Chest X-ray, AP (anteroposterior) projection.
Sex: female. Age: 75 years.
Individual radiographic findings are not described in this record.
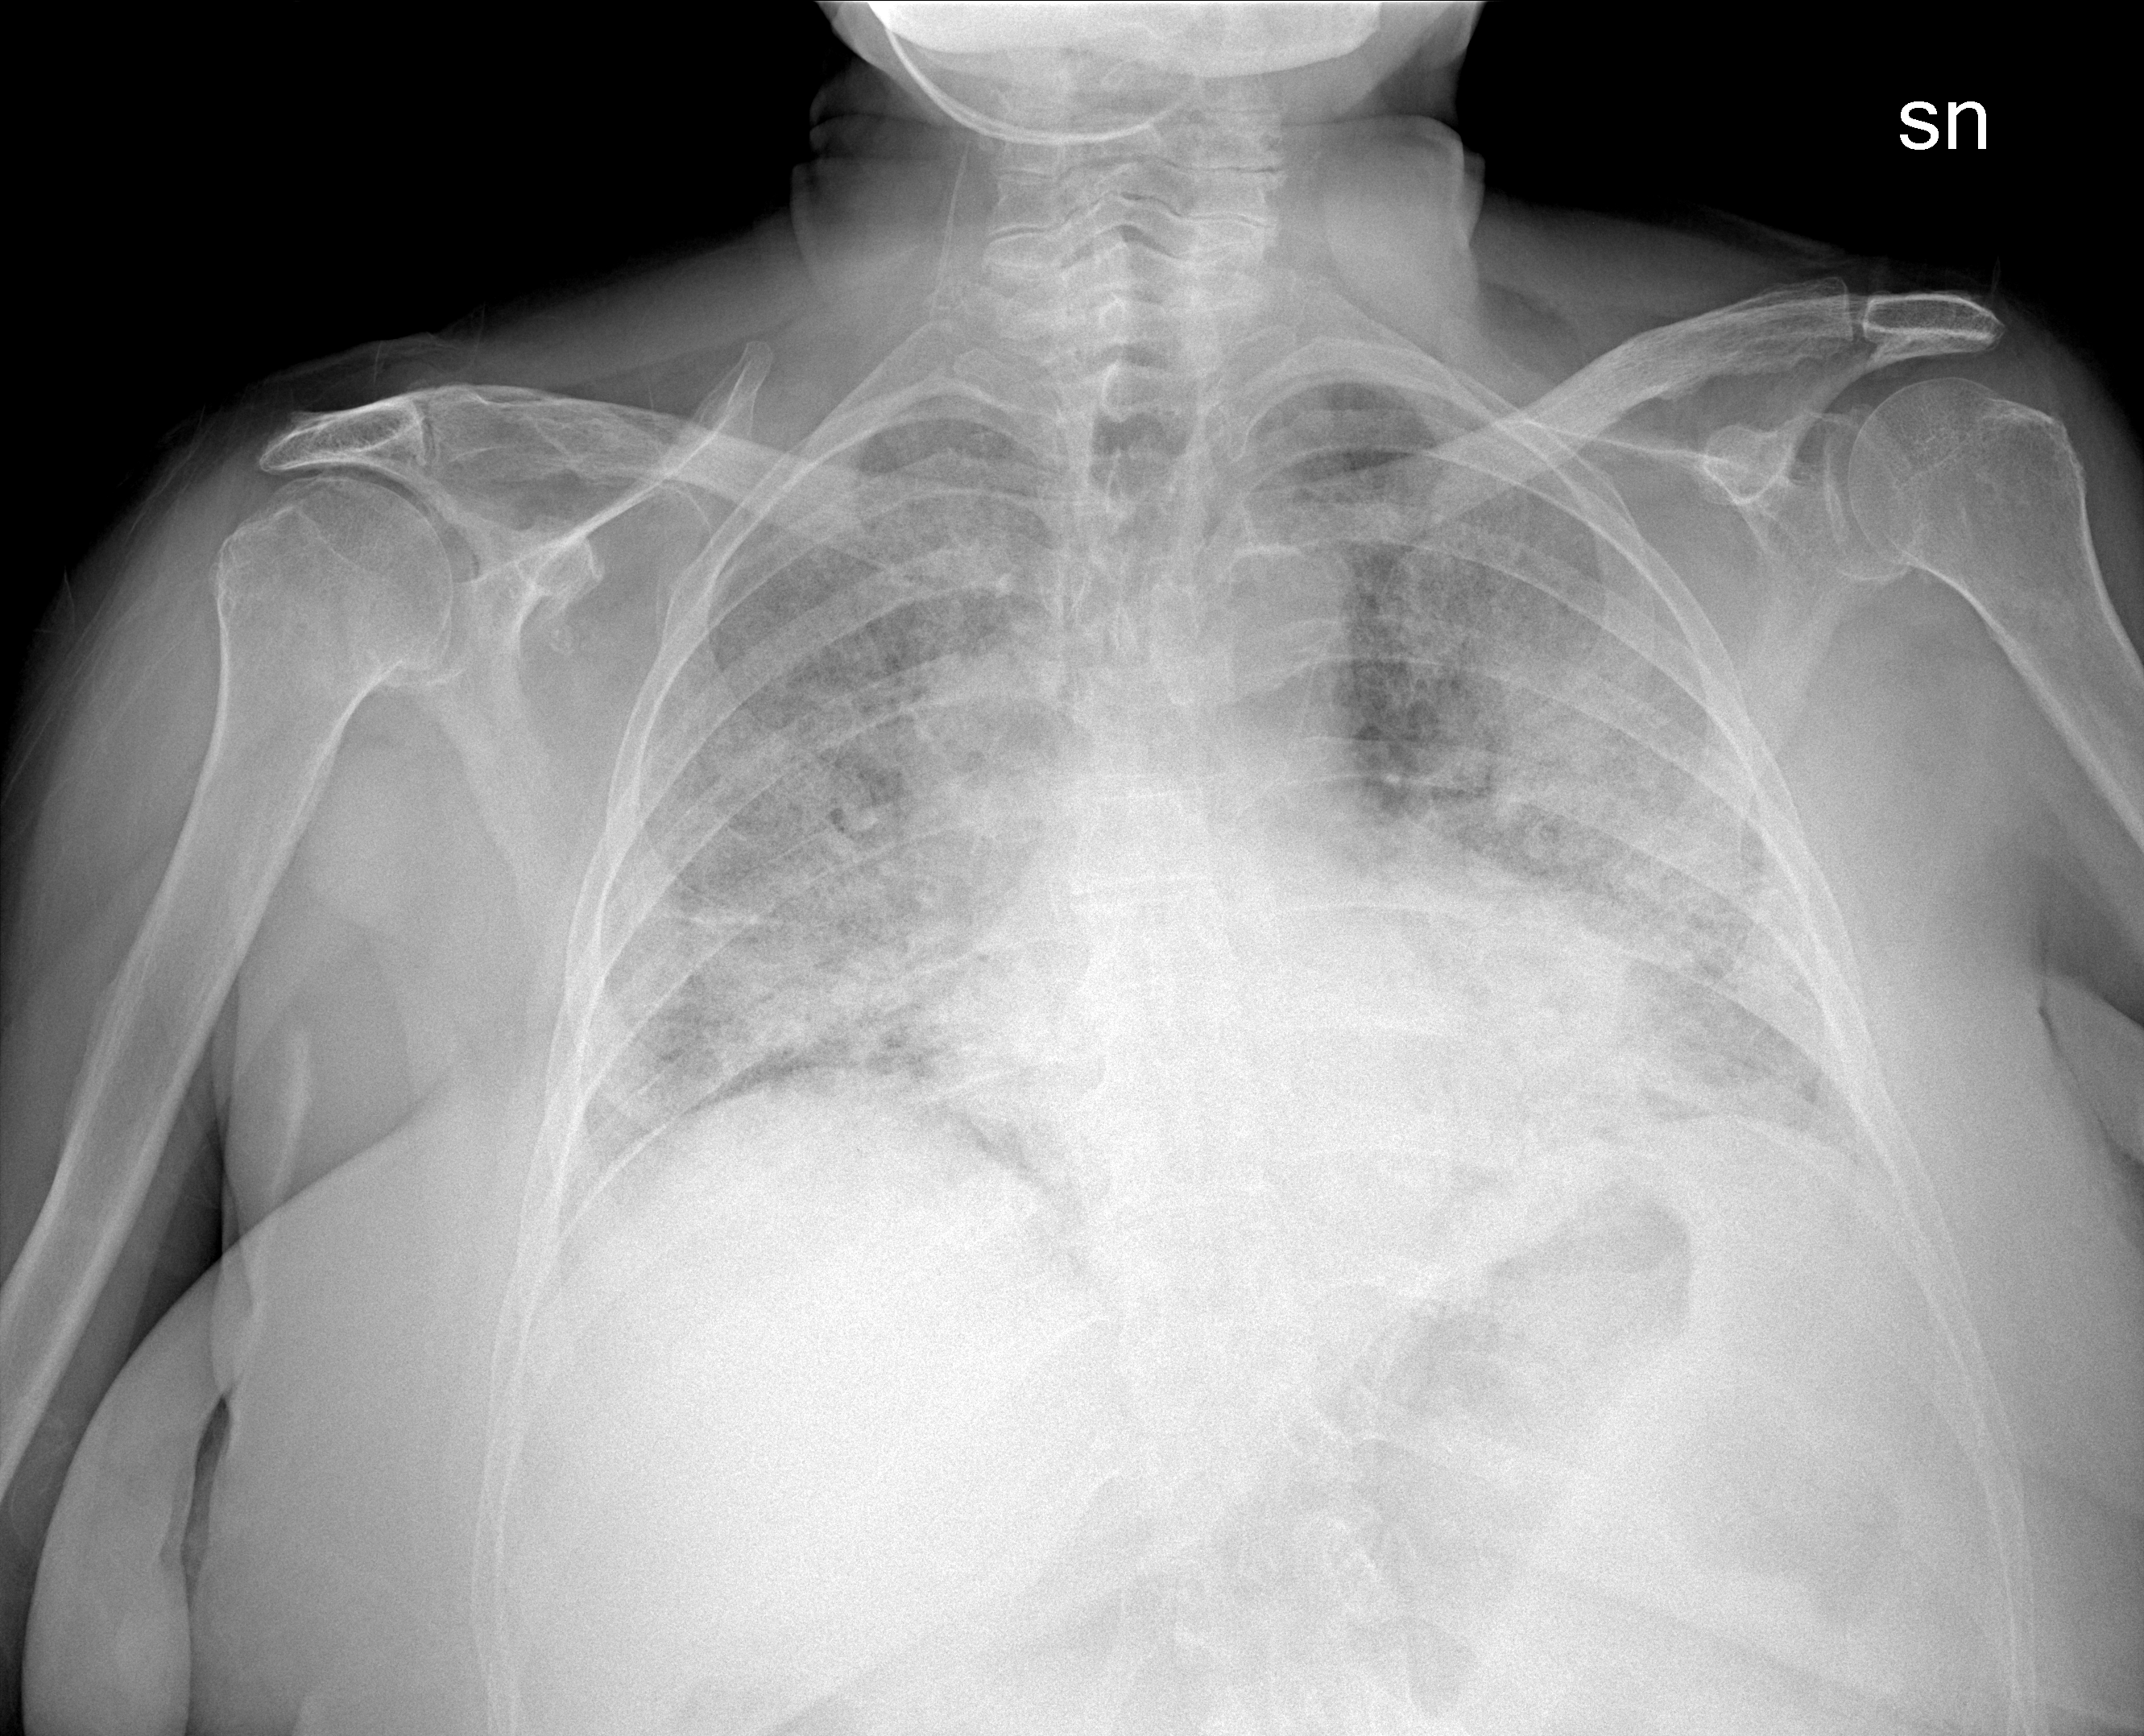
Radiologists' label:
Abnormal finding present.
COVID-19 swab result:
Positive.